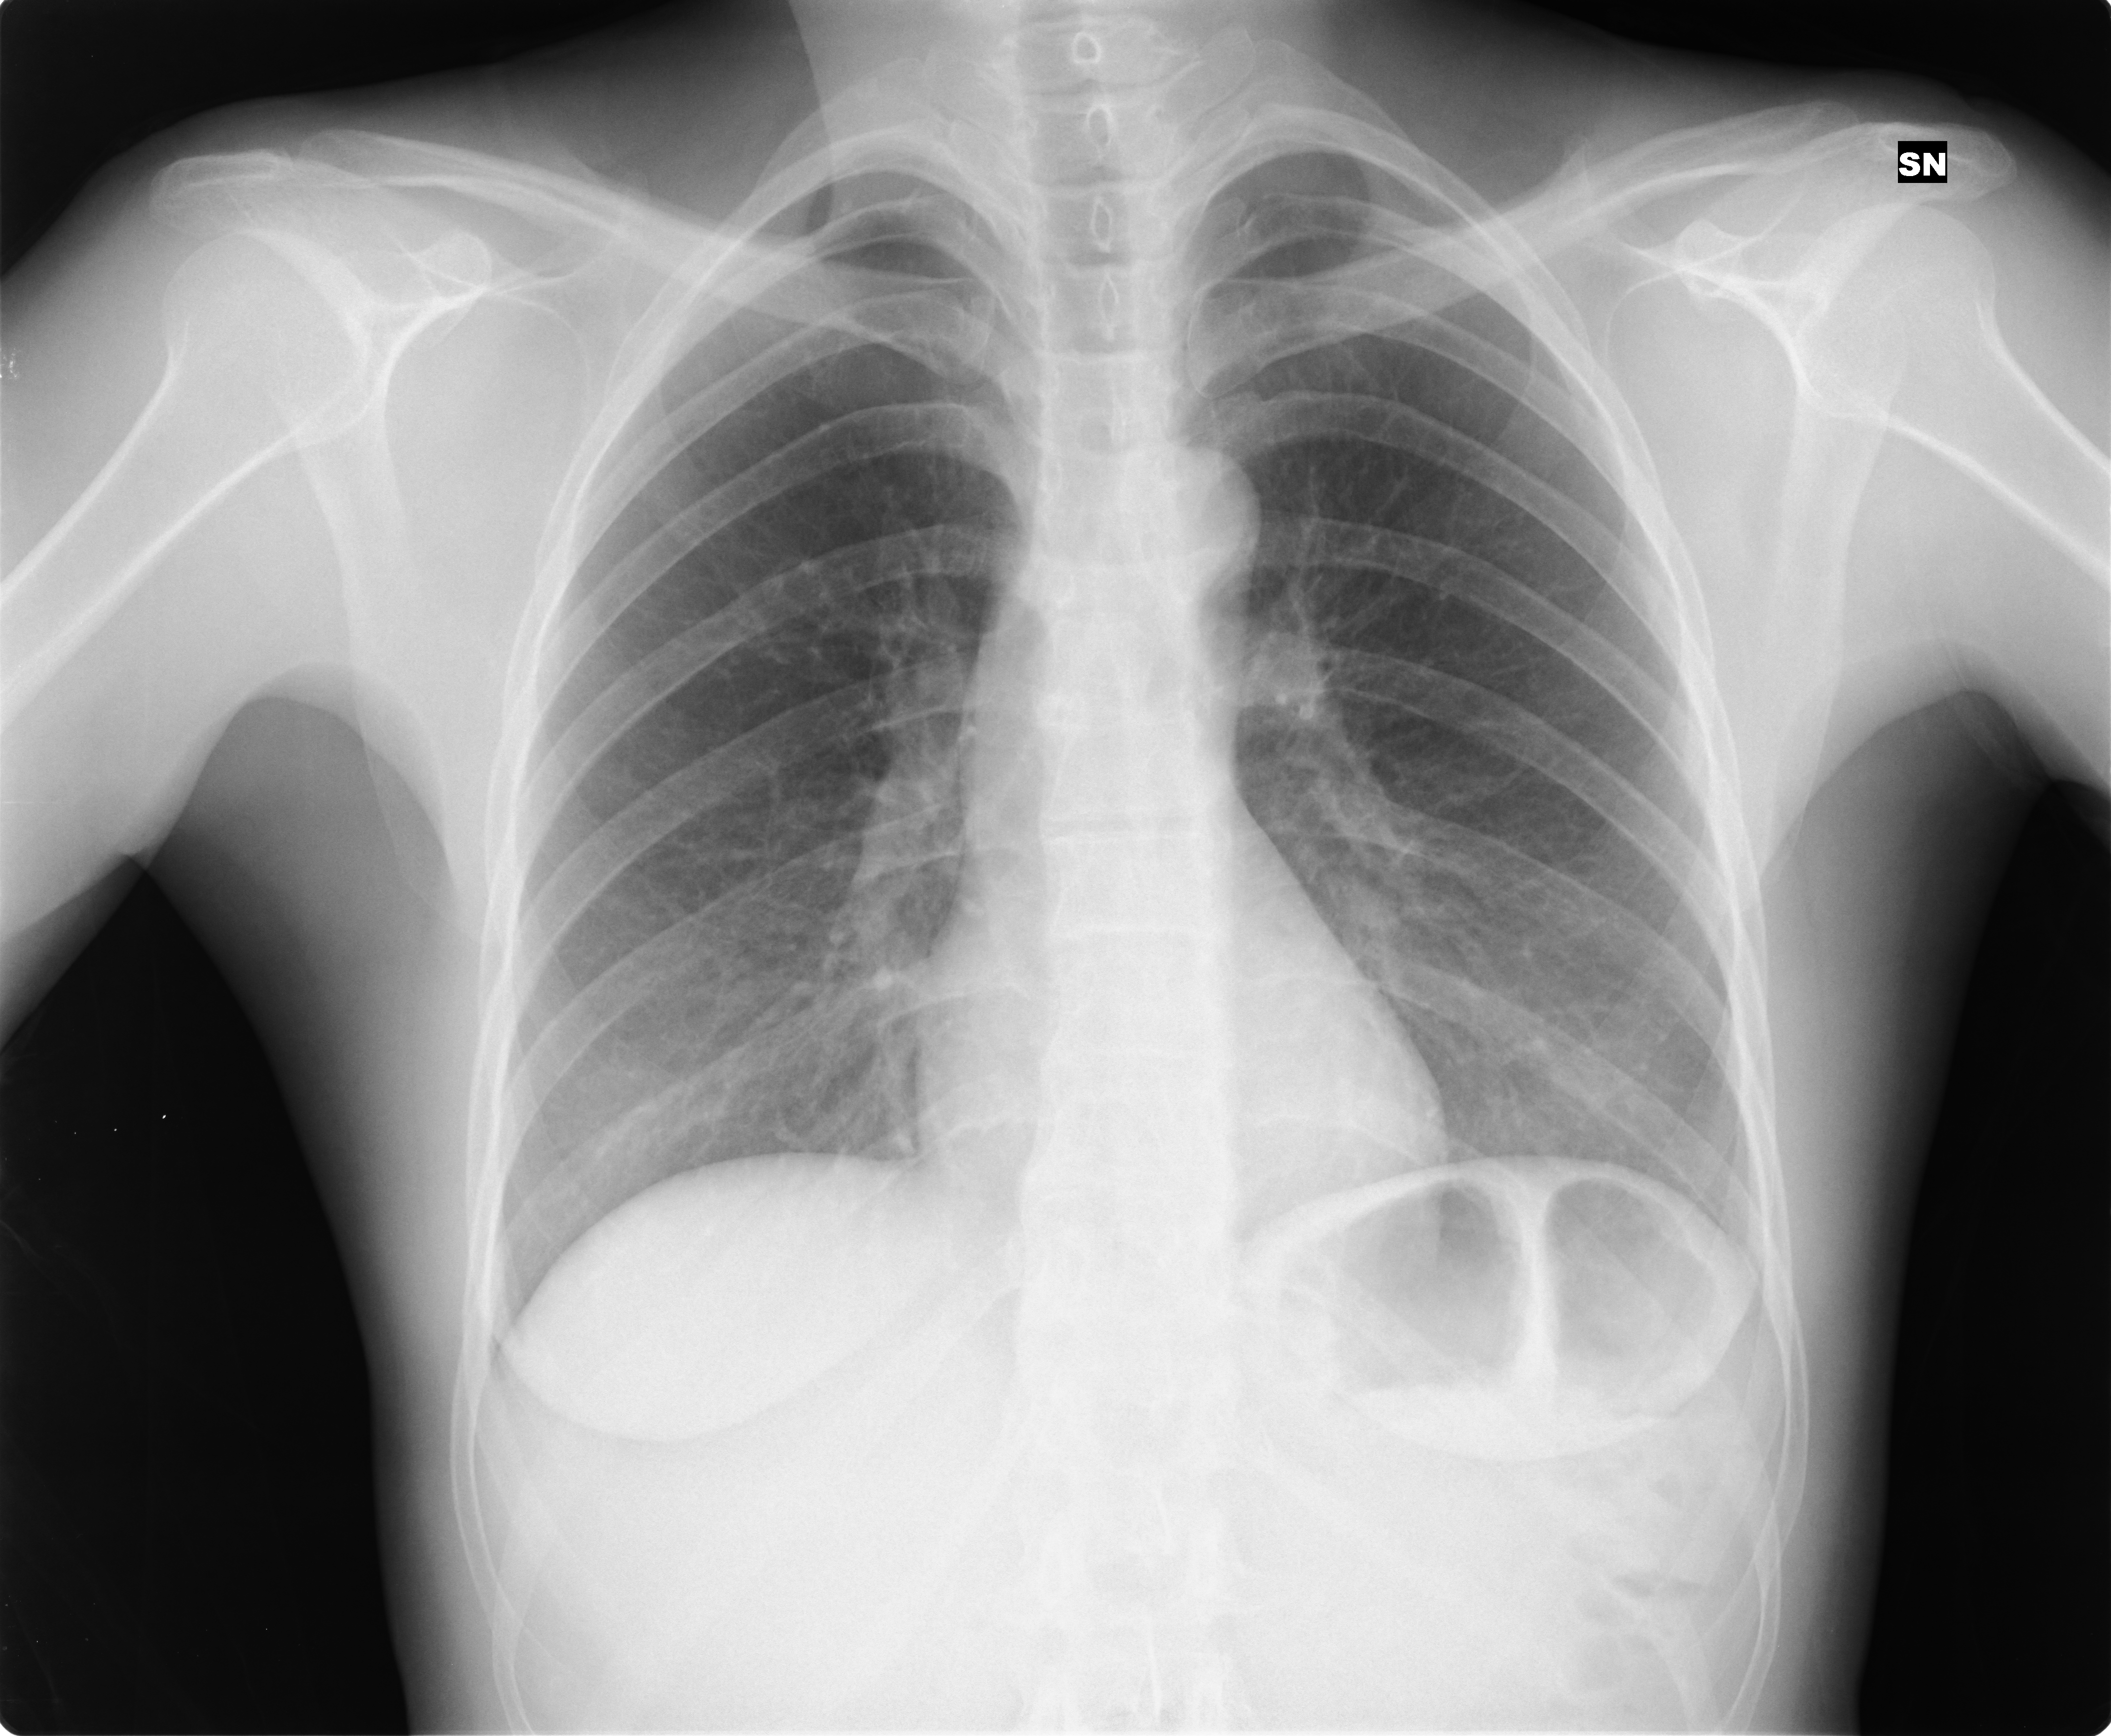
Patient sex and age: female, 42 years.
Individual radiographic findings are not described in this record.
Radiograph of the thorax.
The patient's COVID-19 swab test came back positive.
The radiologists saw no apparent lung abnormality.